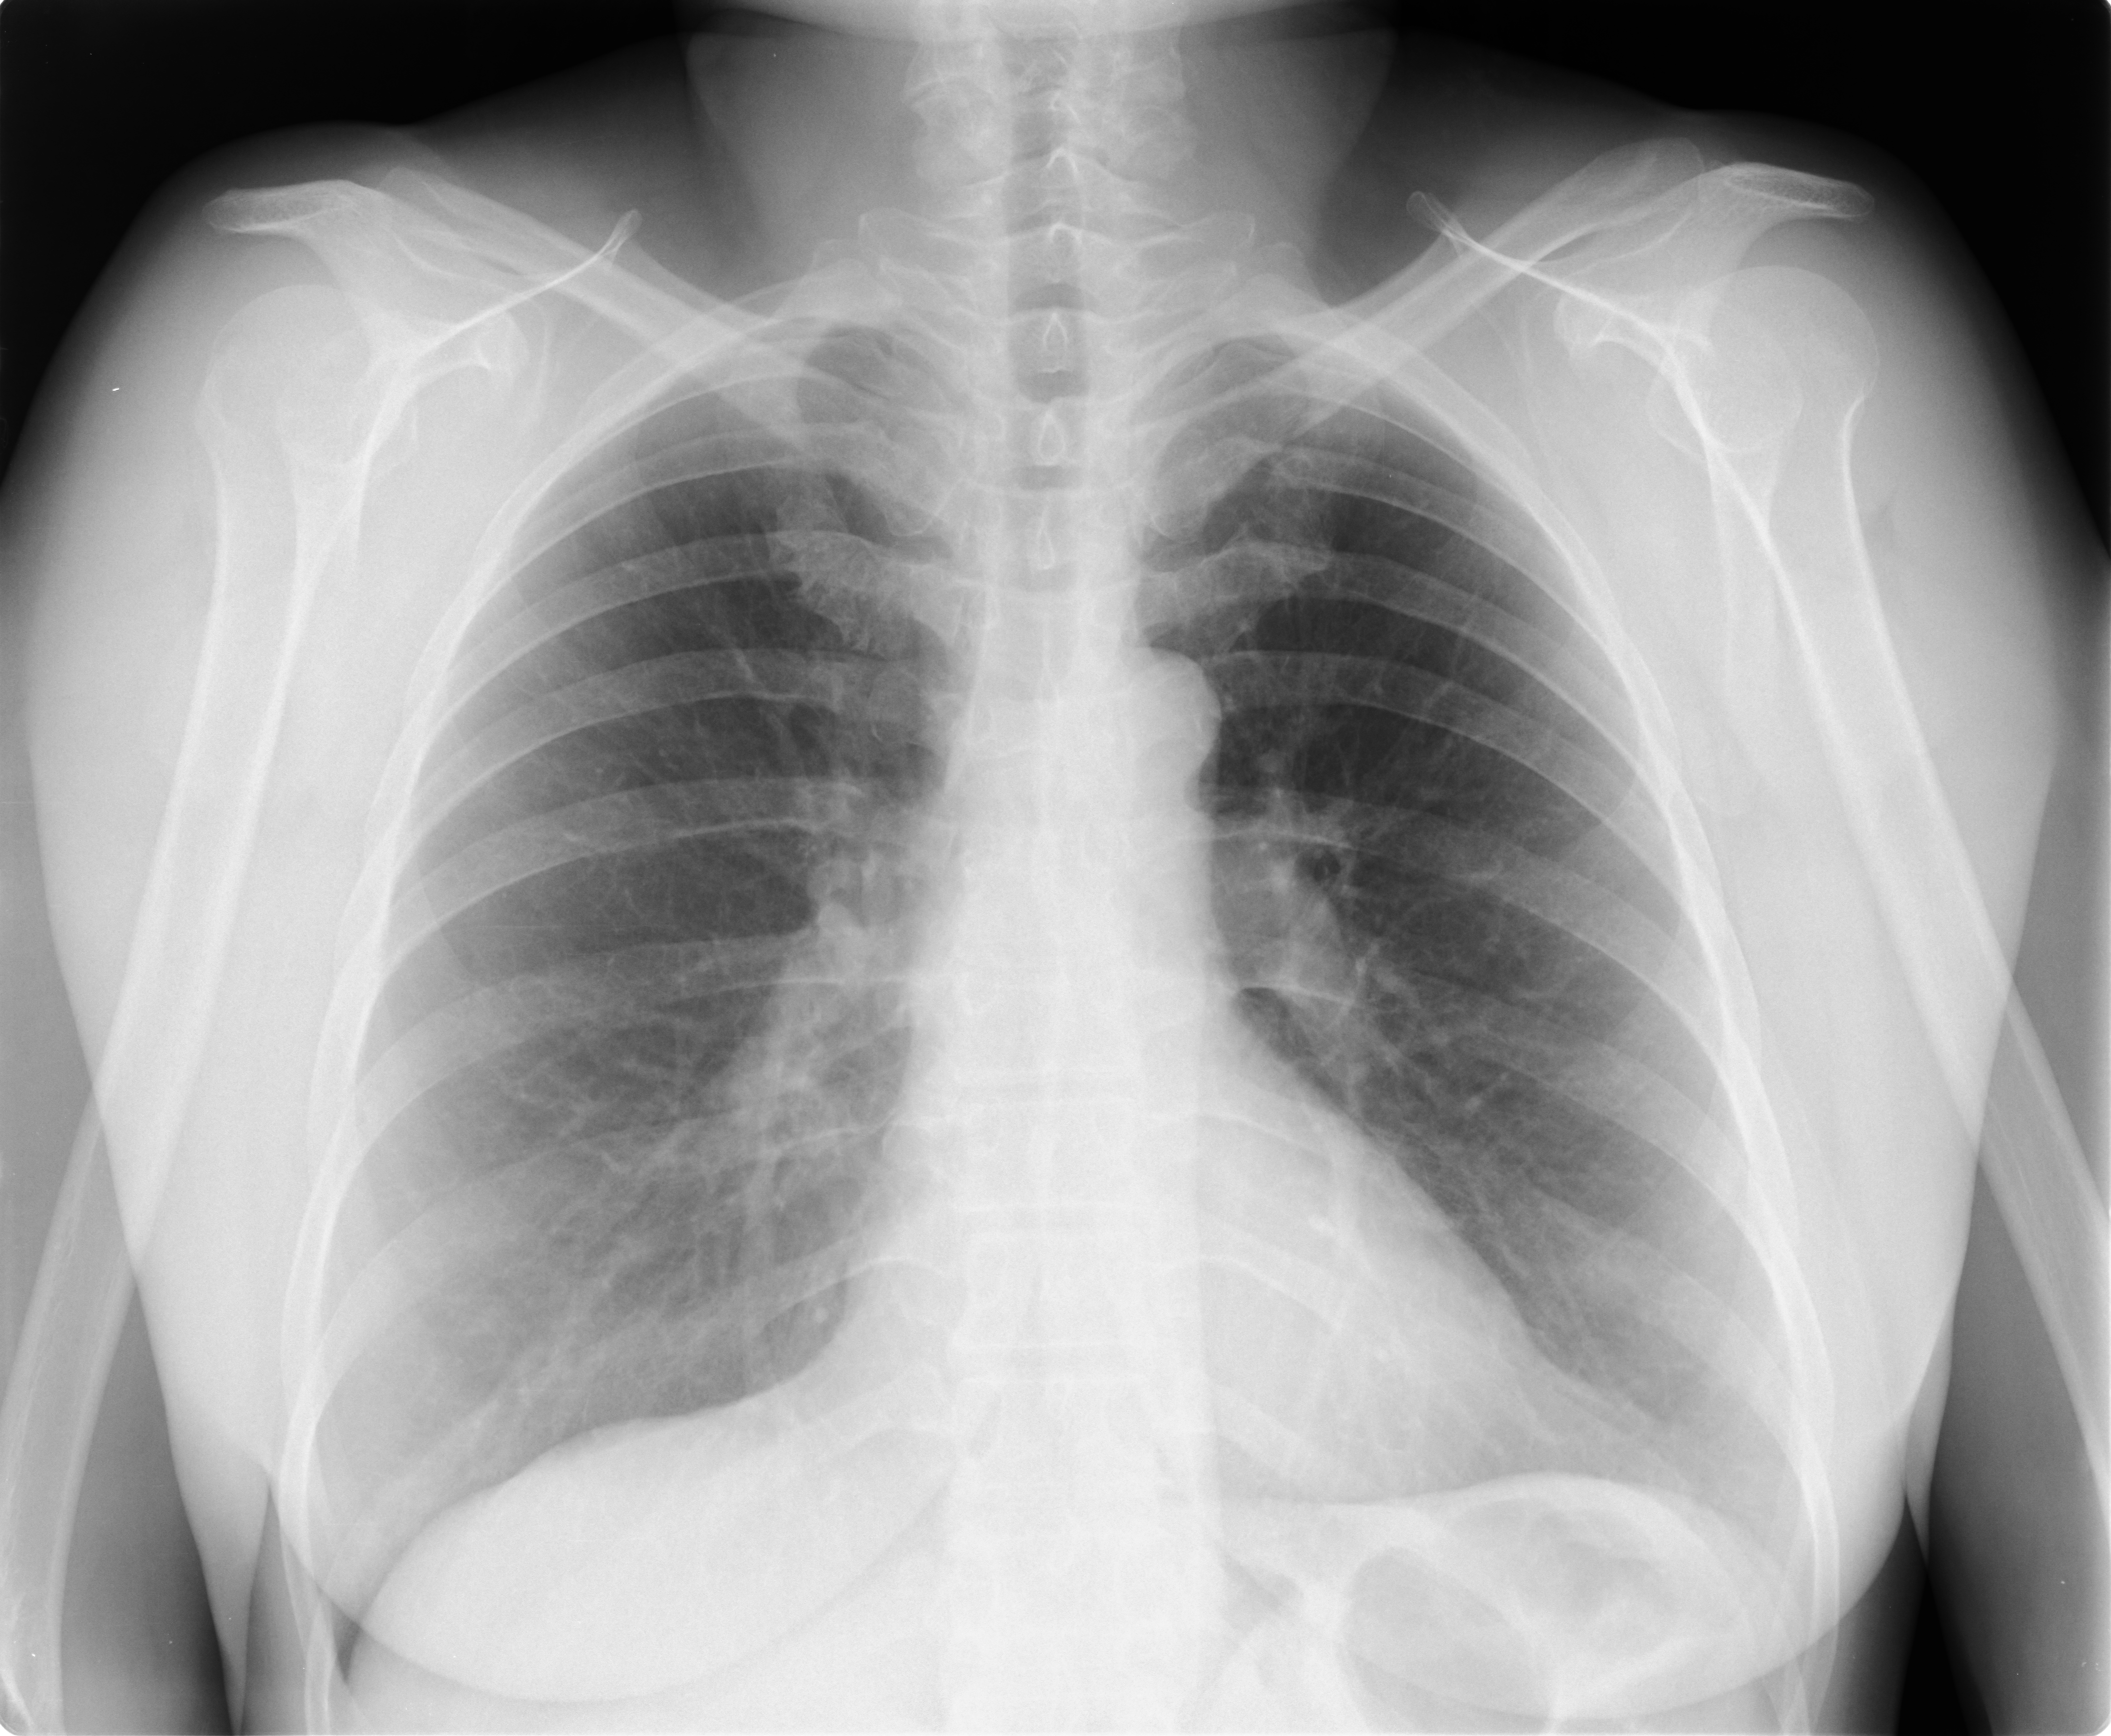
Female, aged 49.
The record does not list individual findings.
This is a radiograph of the chest.
Radiologists classed the examination as showing no apparent lung pathology.
The patient tested negative for COVID-19 on a nasopharyngeal swab.